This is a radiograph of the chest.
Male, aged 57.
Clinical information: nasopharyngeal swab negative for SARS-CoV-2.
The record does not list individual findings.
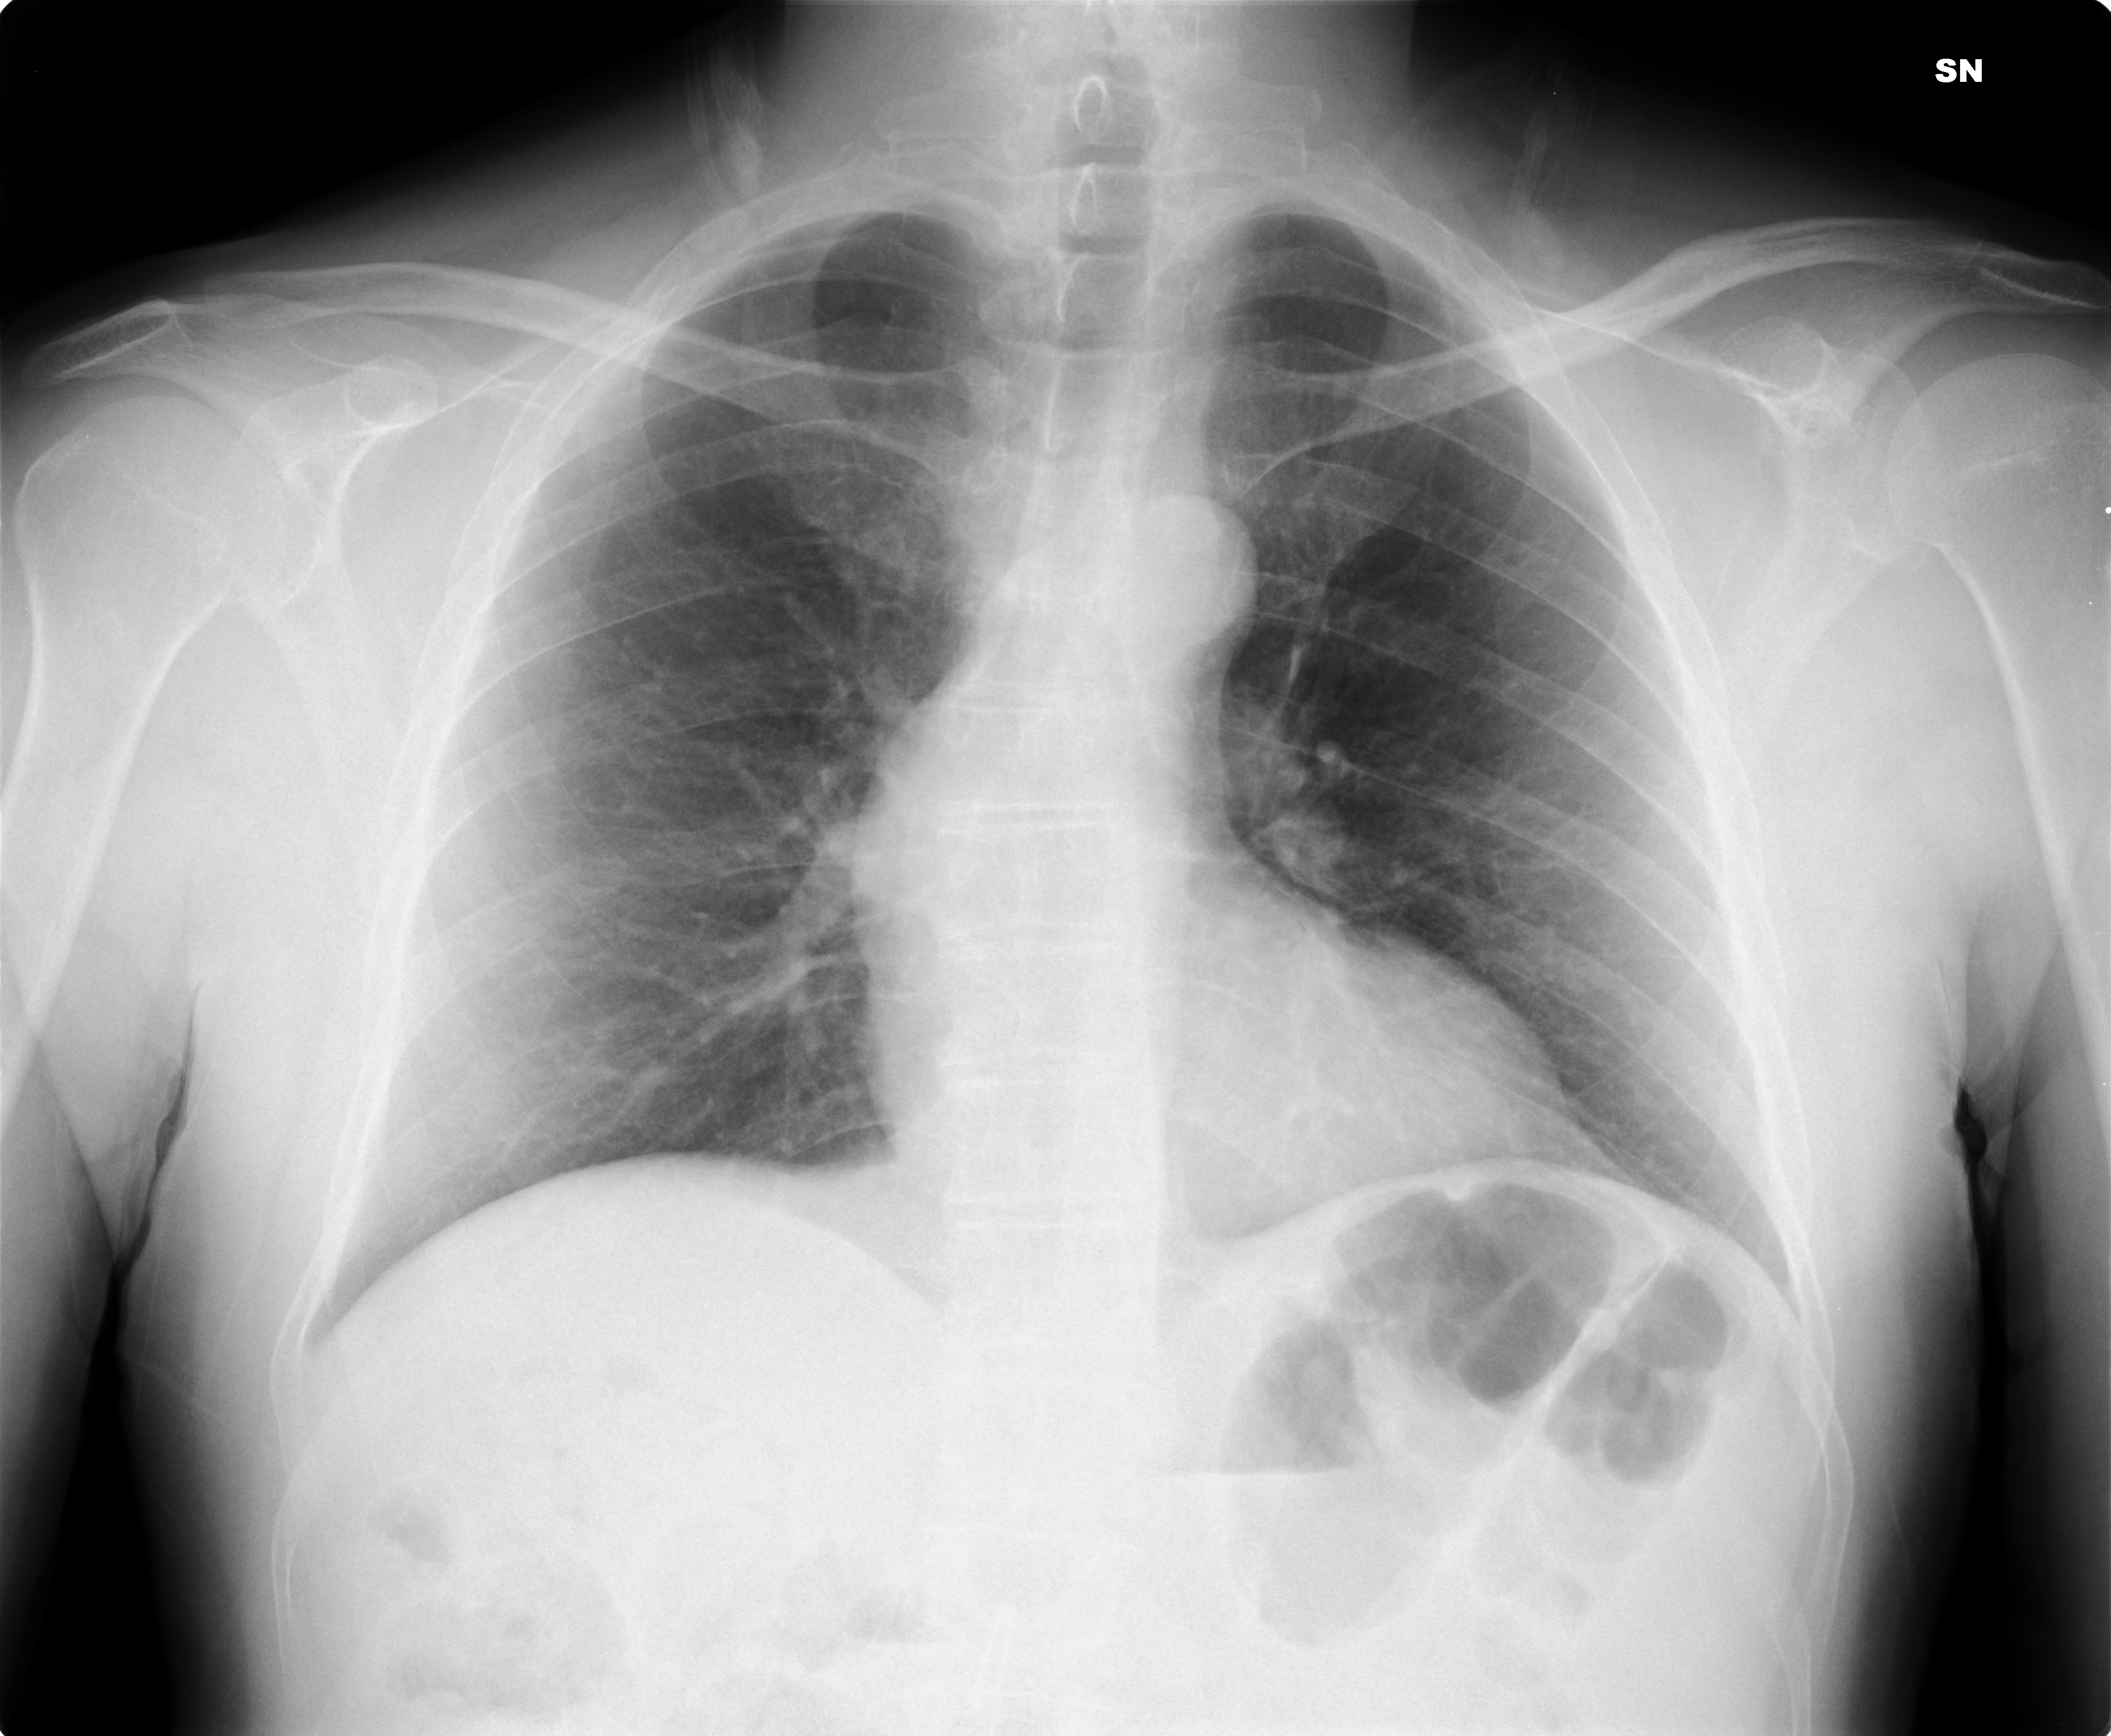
Radiologists classed the examination as showing no apparent lung pathology.